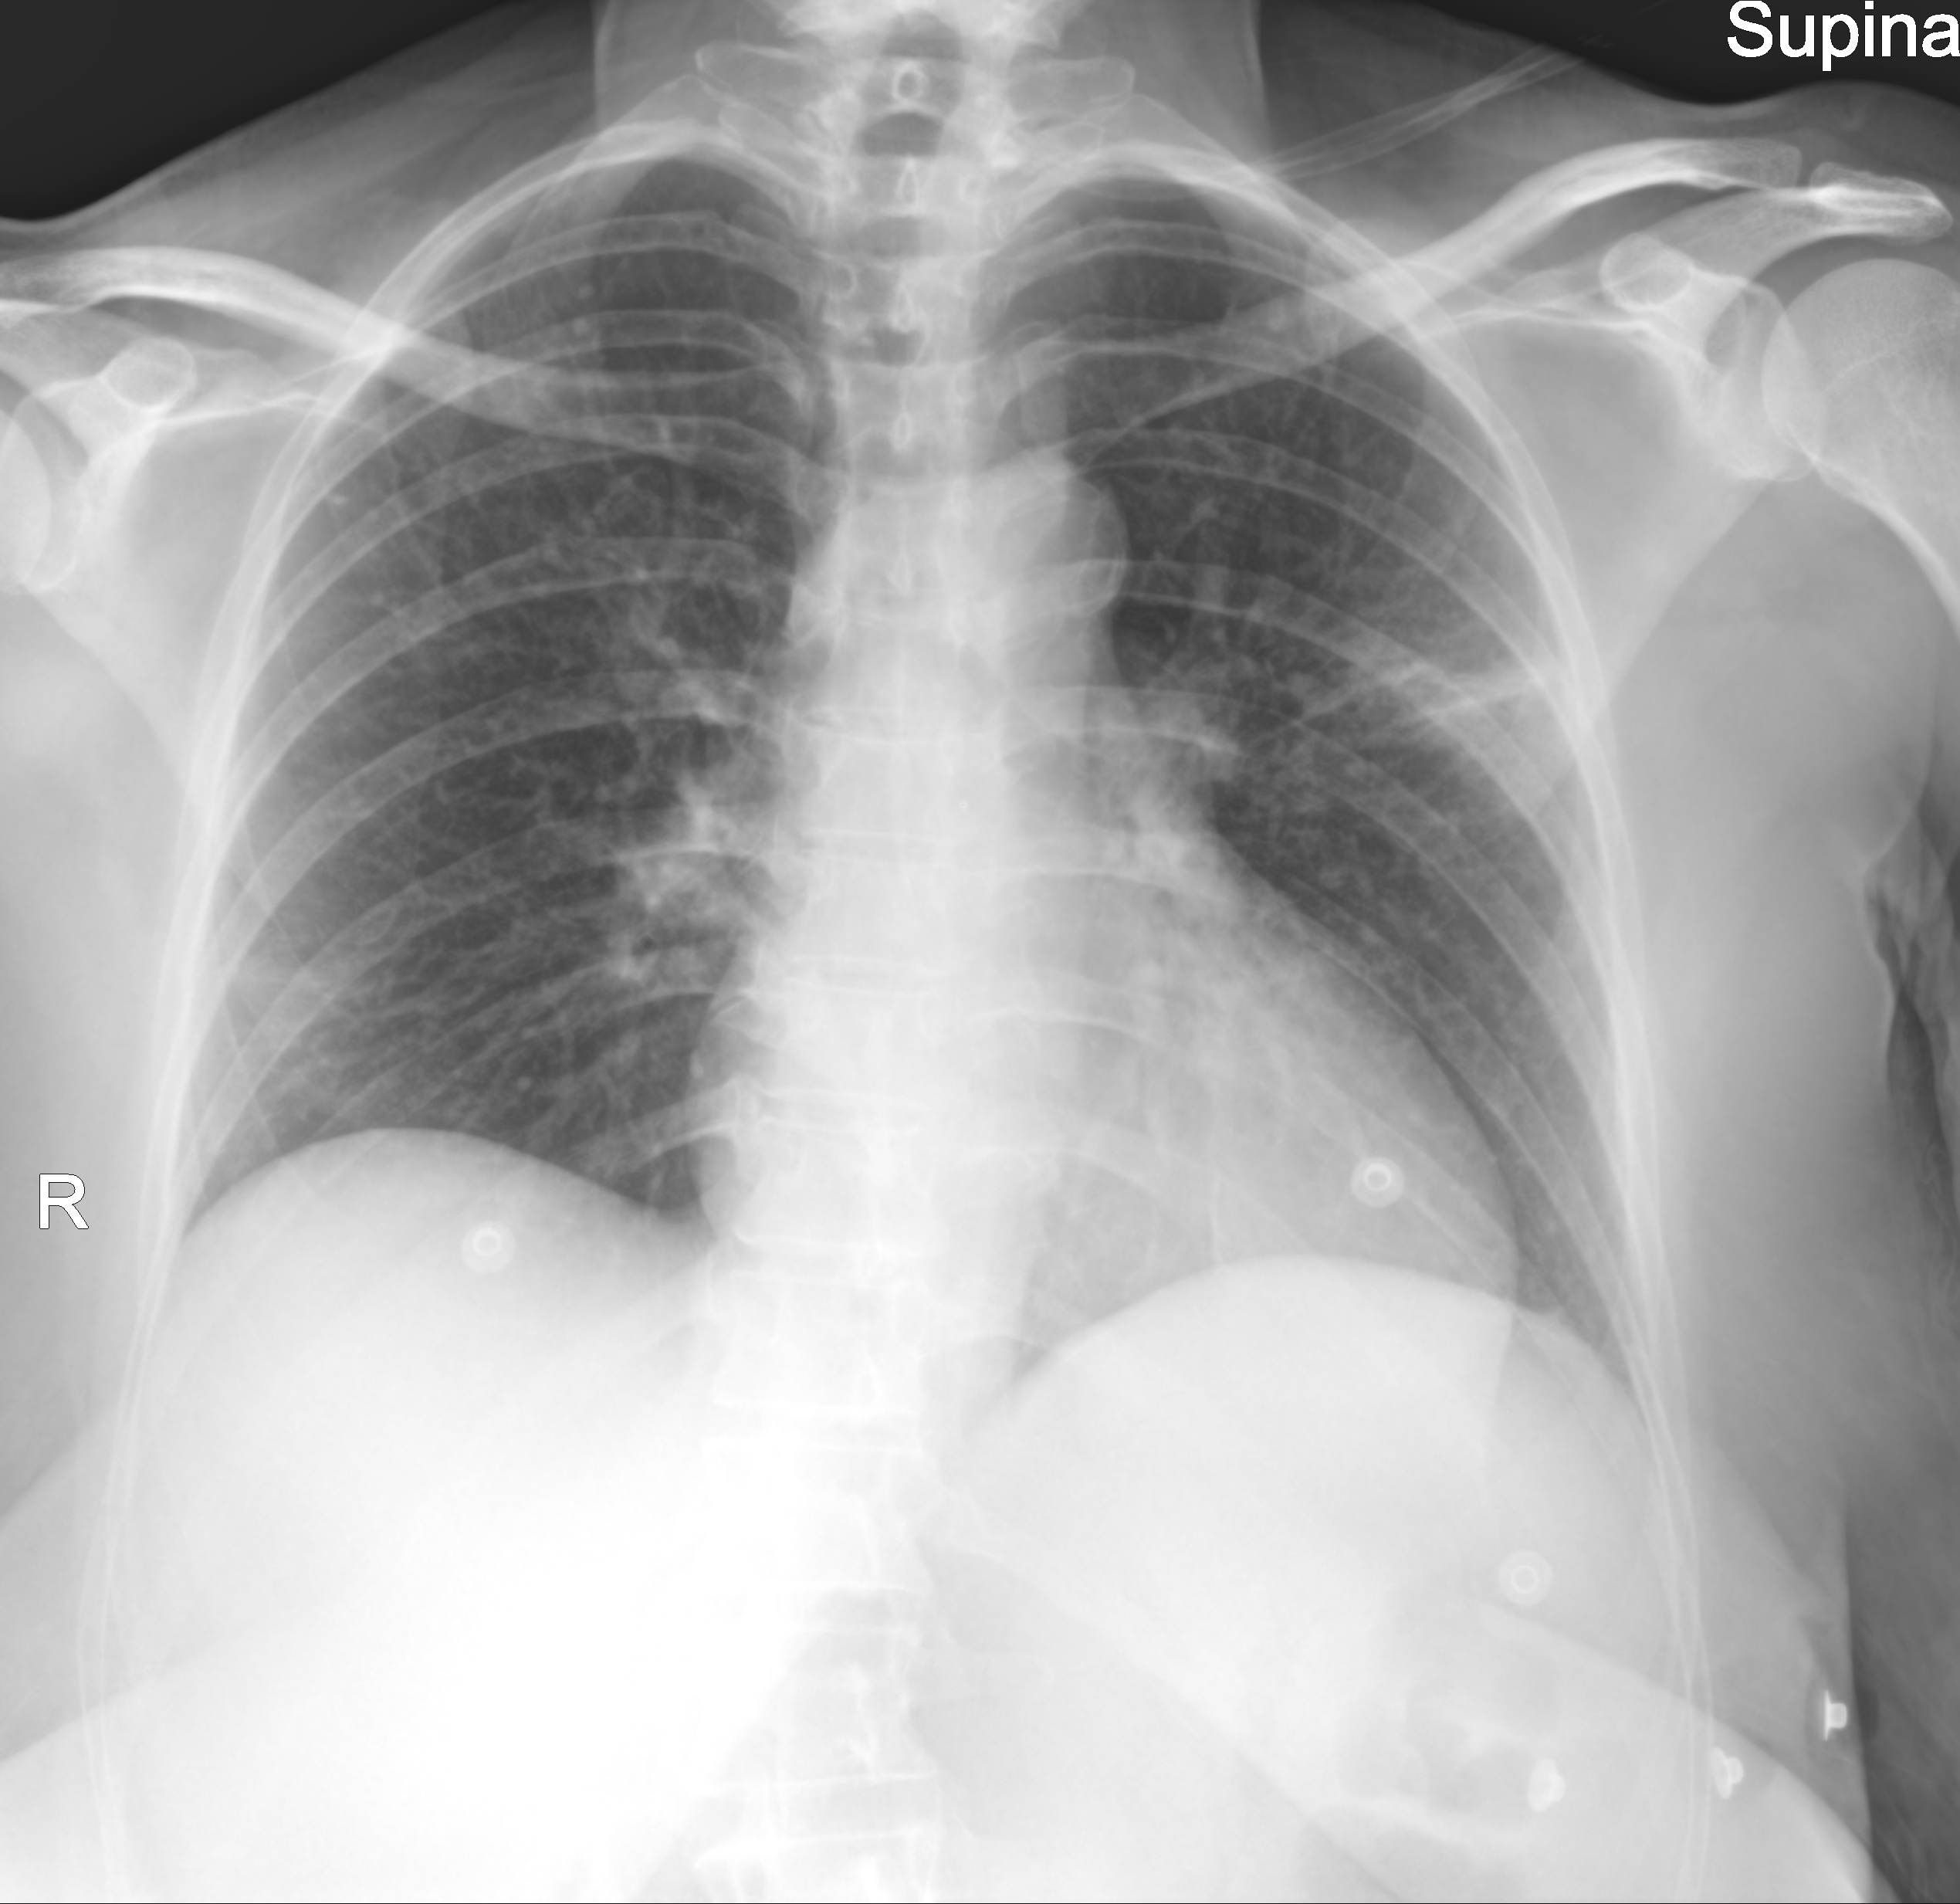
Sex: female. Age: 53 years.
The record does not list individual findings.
Chest X-ray, anteroposterior (AP) projection.
LABORATORY (SARS-CoV-2, nasopharyngeal swab):
Positive (virus detected).